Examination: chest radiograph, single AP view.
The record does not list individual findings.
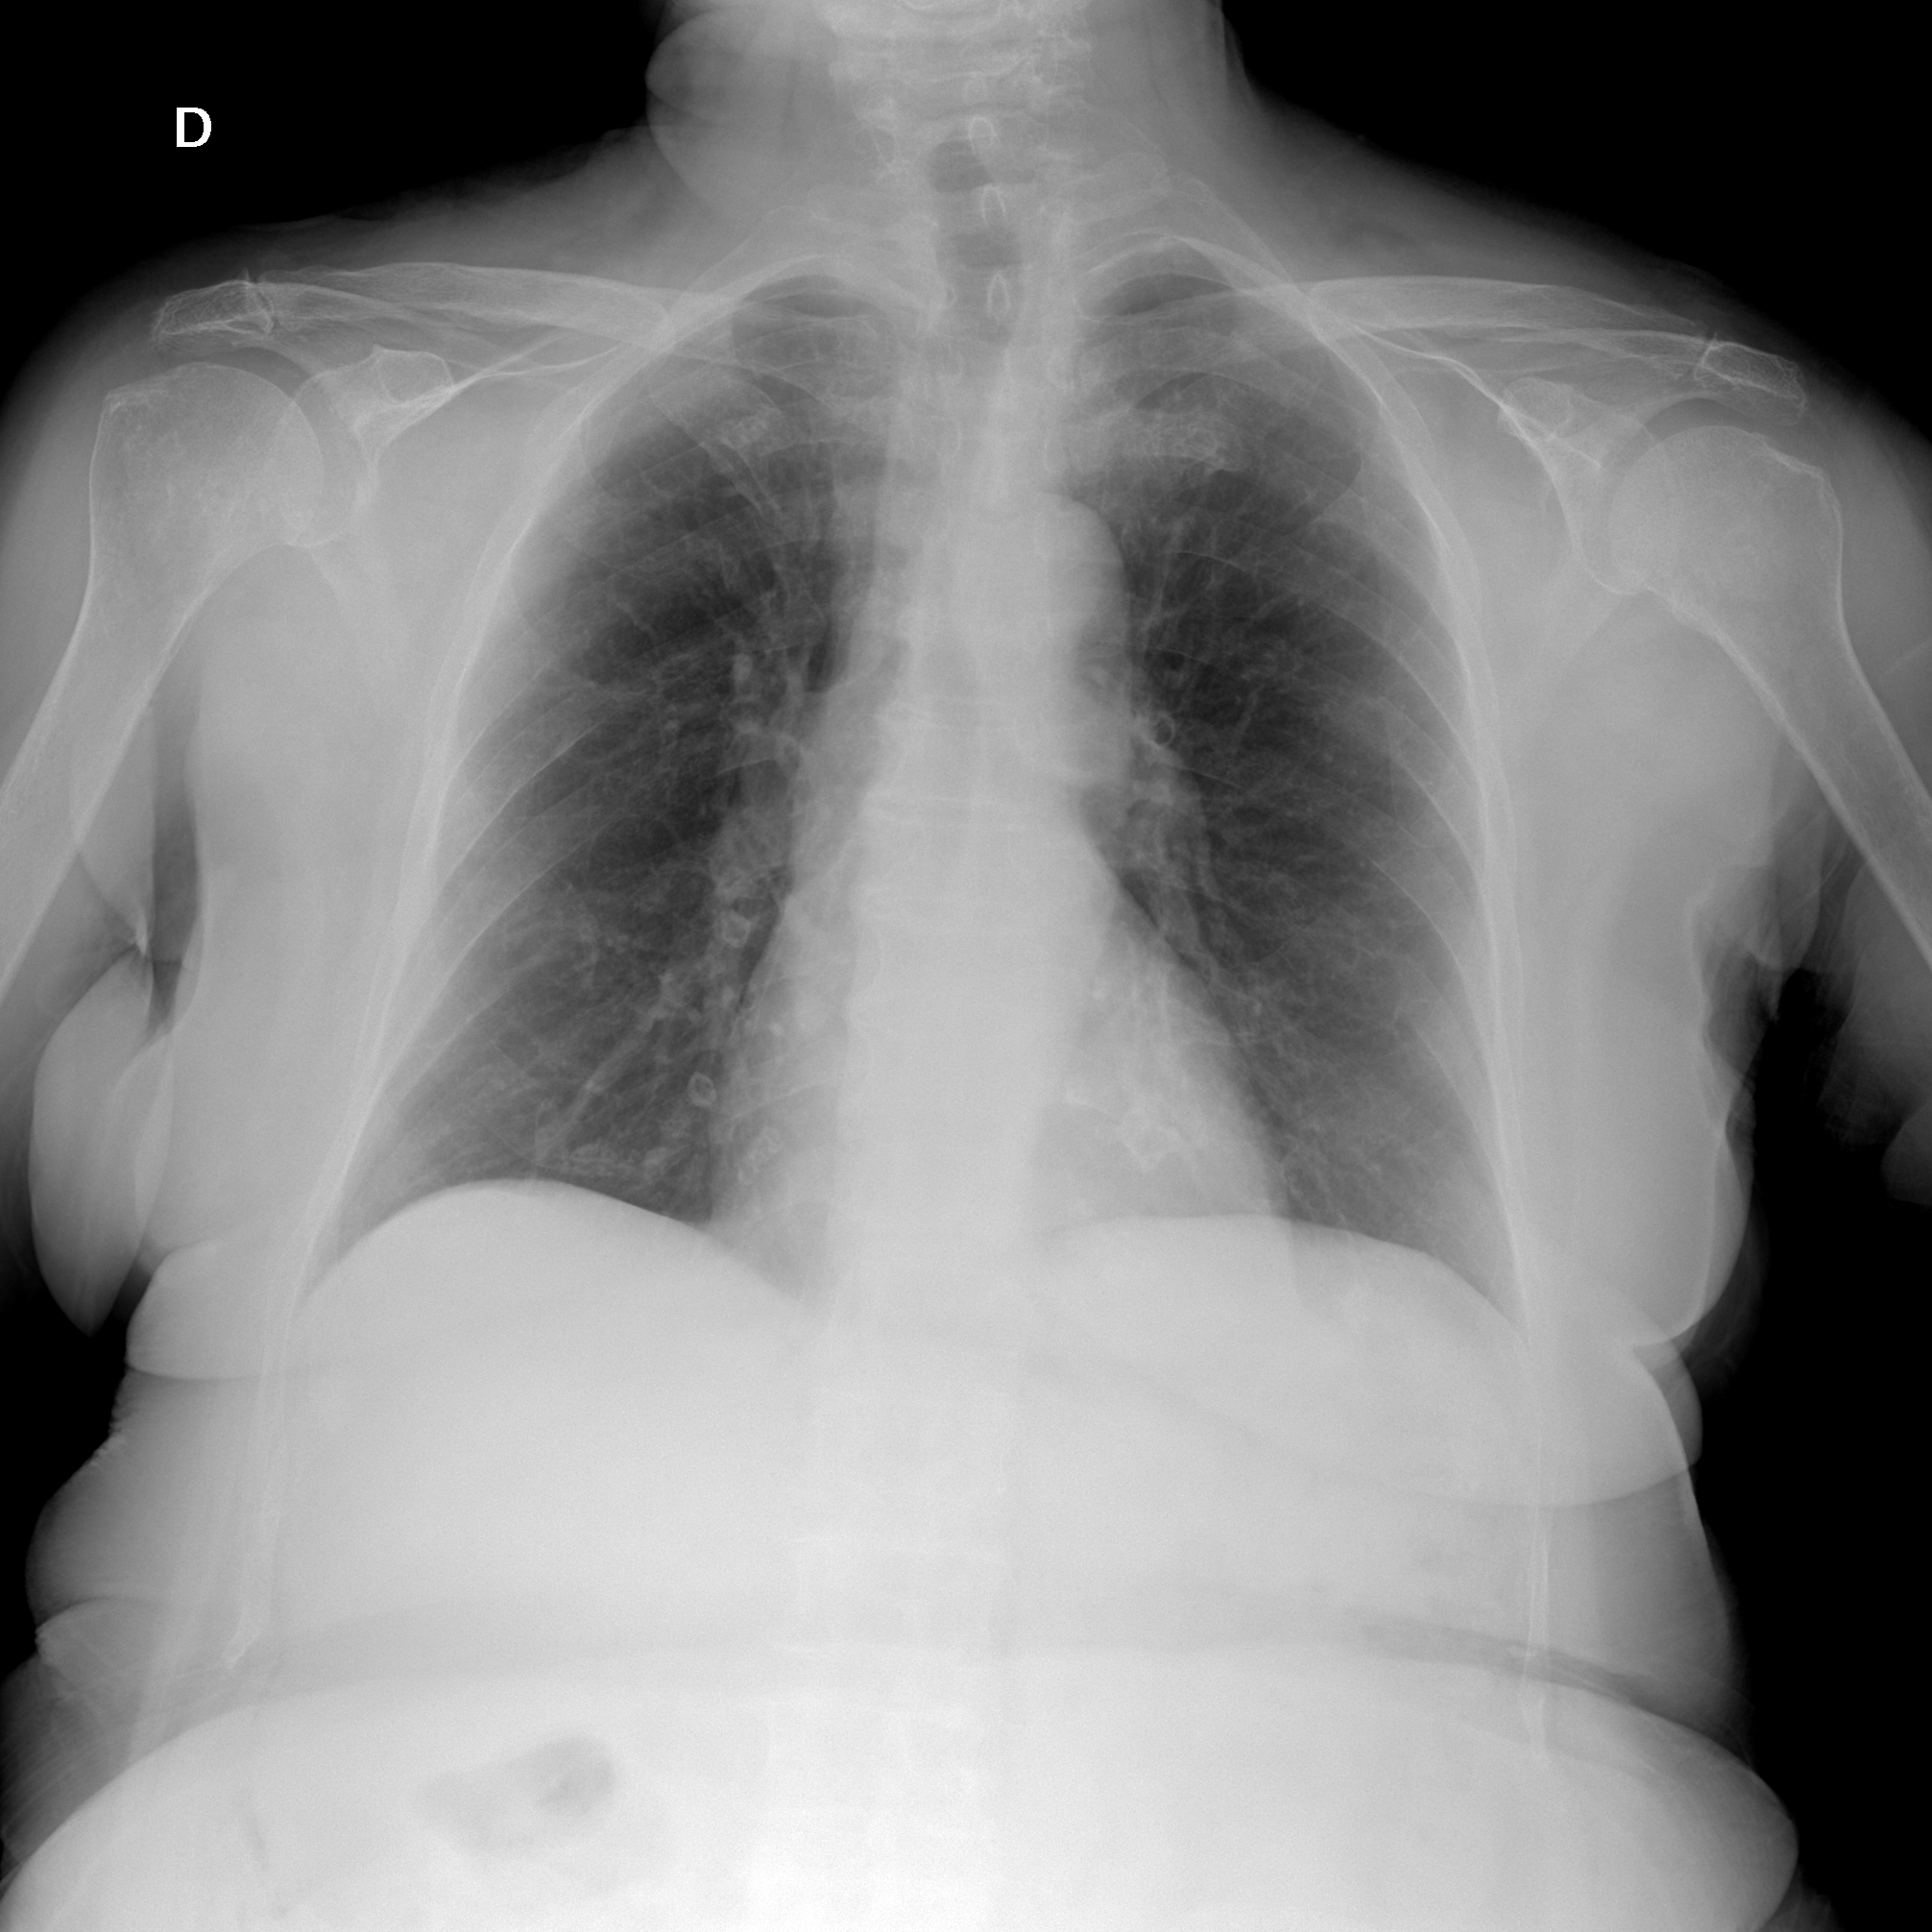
The patient tested negative for COVID-19 on a nasopharyngeal swab.
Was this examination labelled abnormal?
No. No apparent lung pathology was recorded.